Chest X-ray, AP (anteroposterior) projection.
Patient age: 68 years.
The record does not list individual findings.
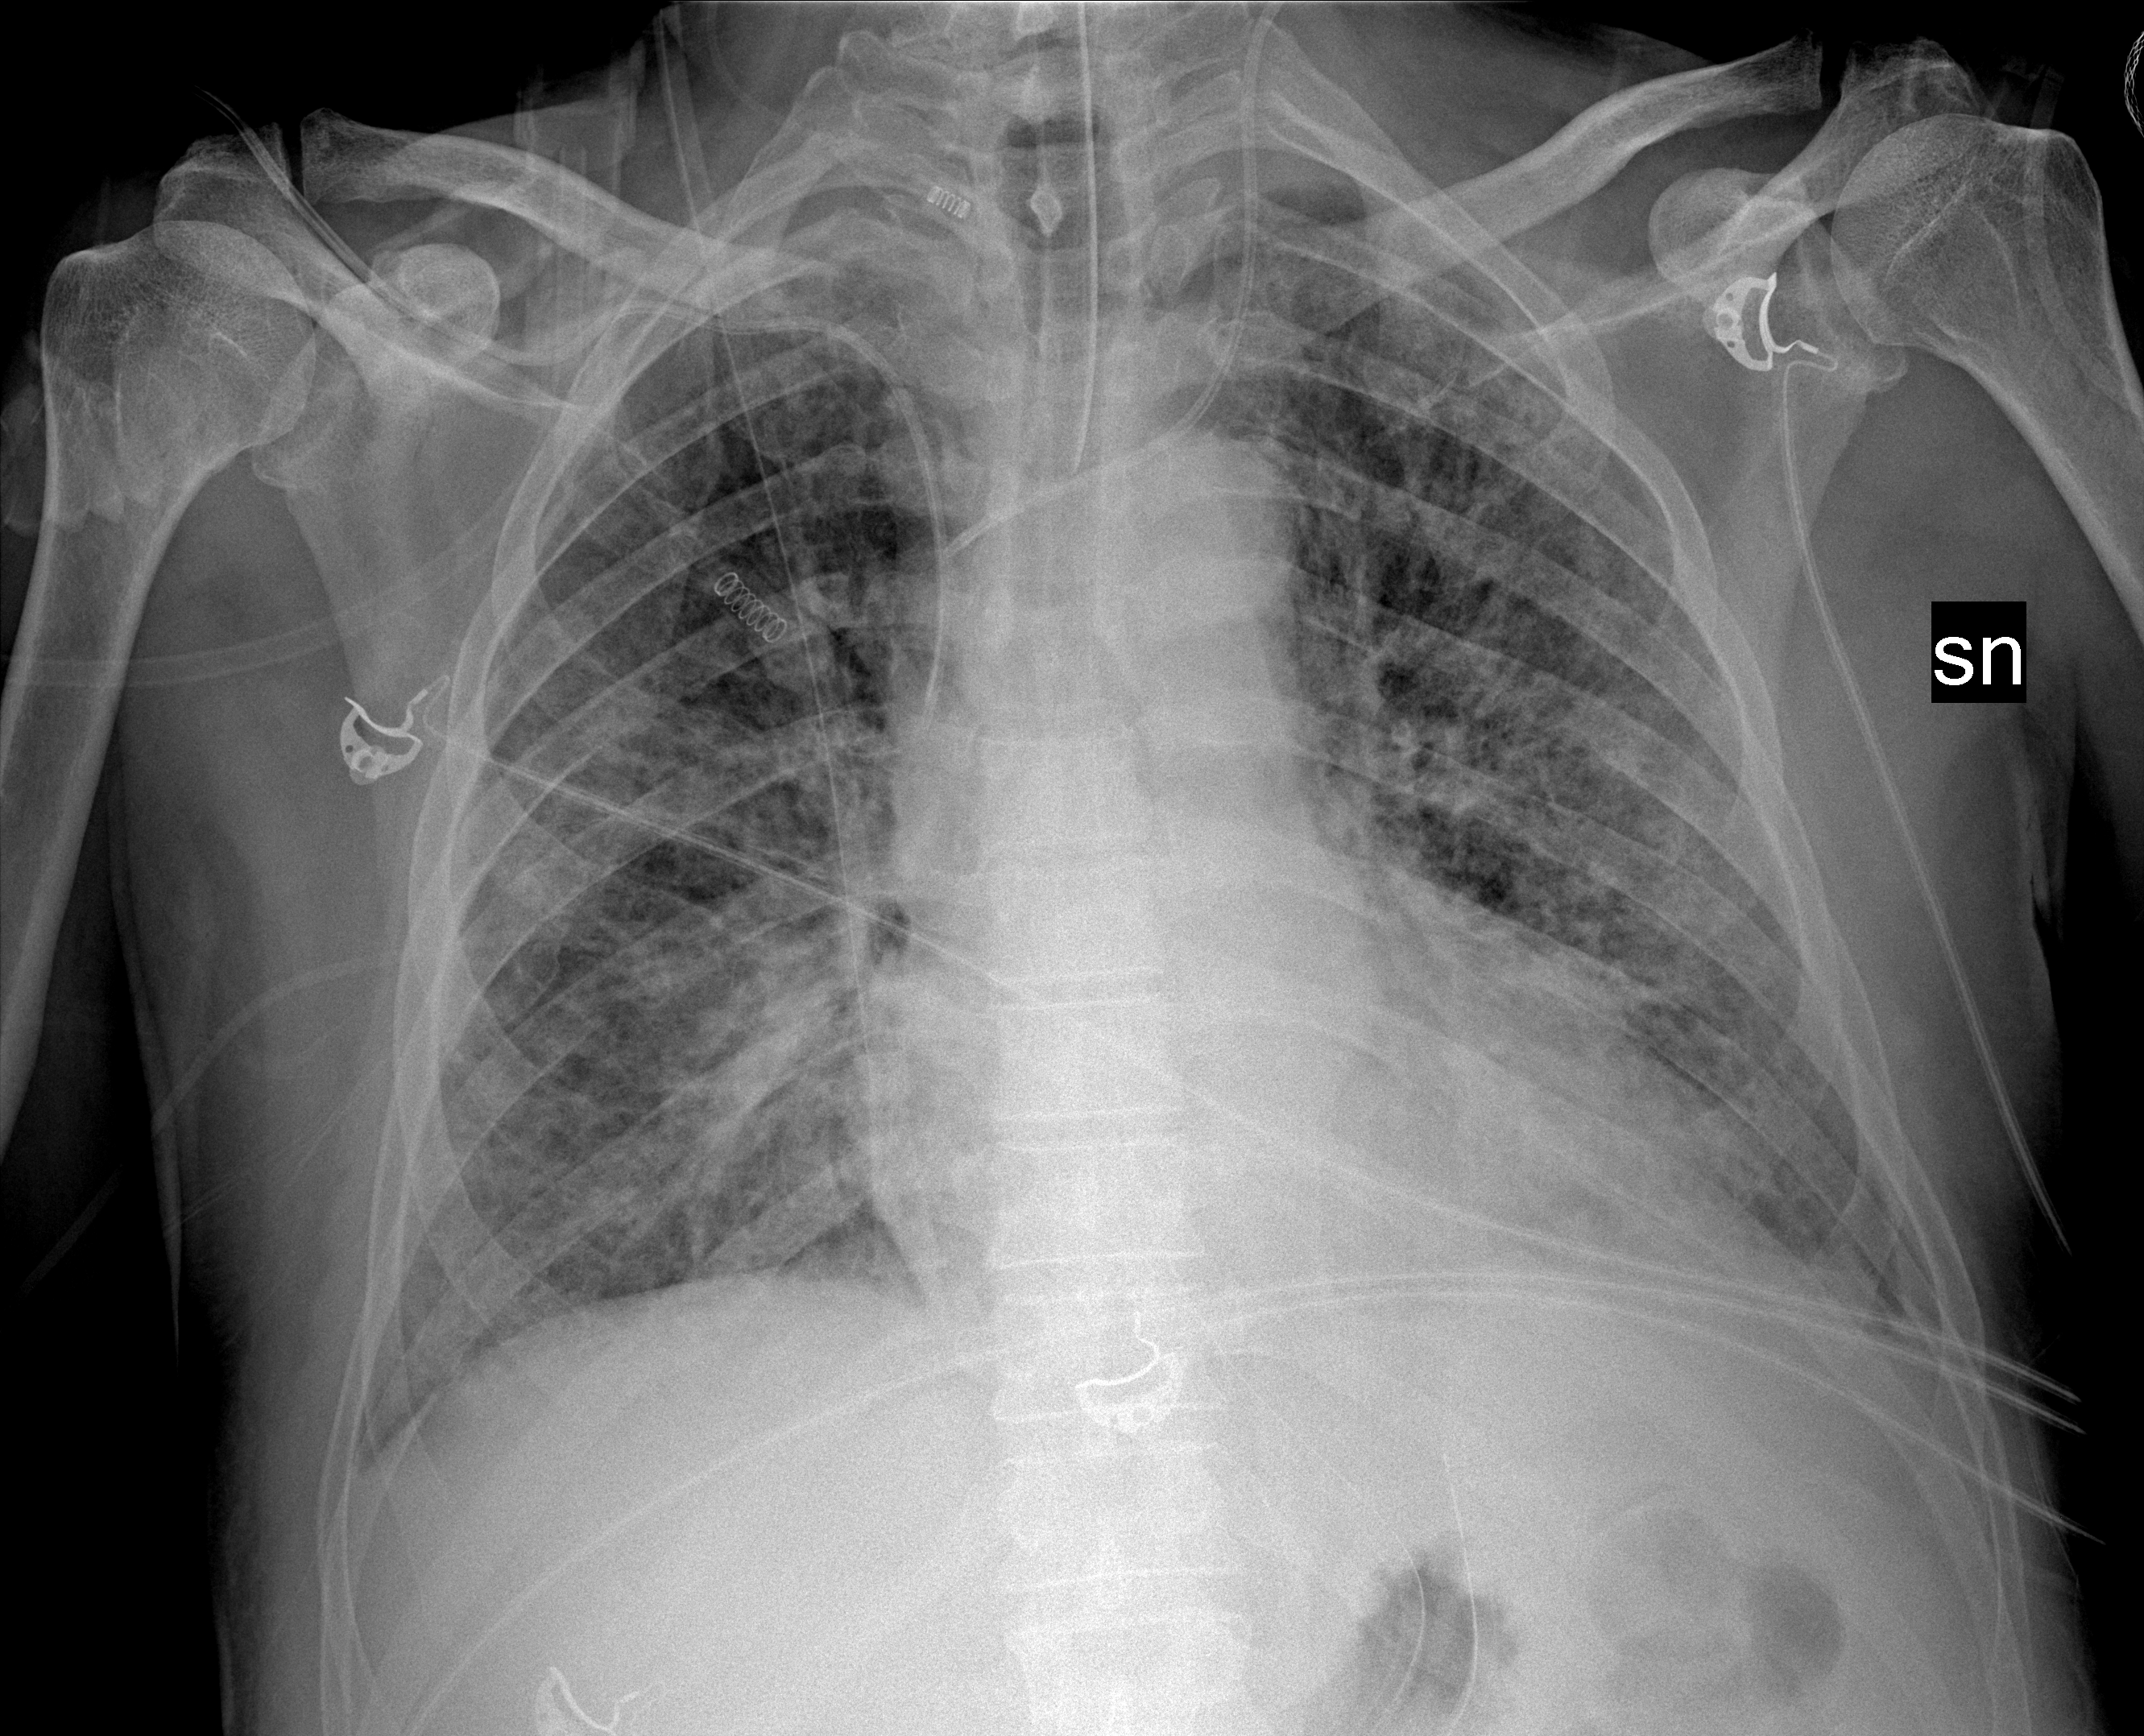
Sex: male
Radiologist review: radiological finding recorded
COVID-19 swab: positive